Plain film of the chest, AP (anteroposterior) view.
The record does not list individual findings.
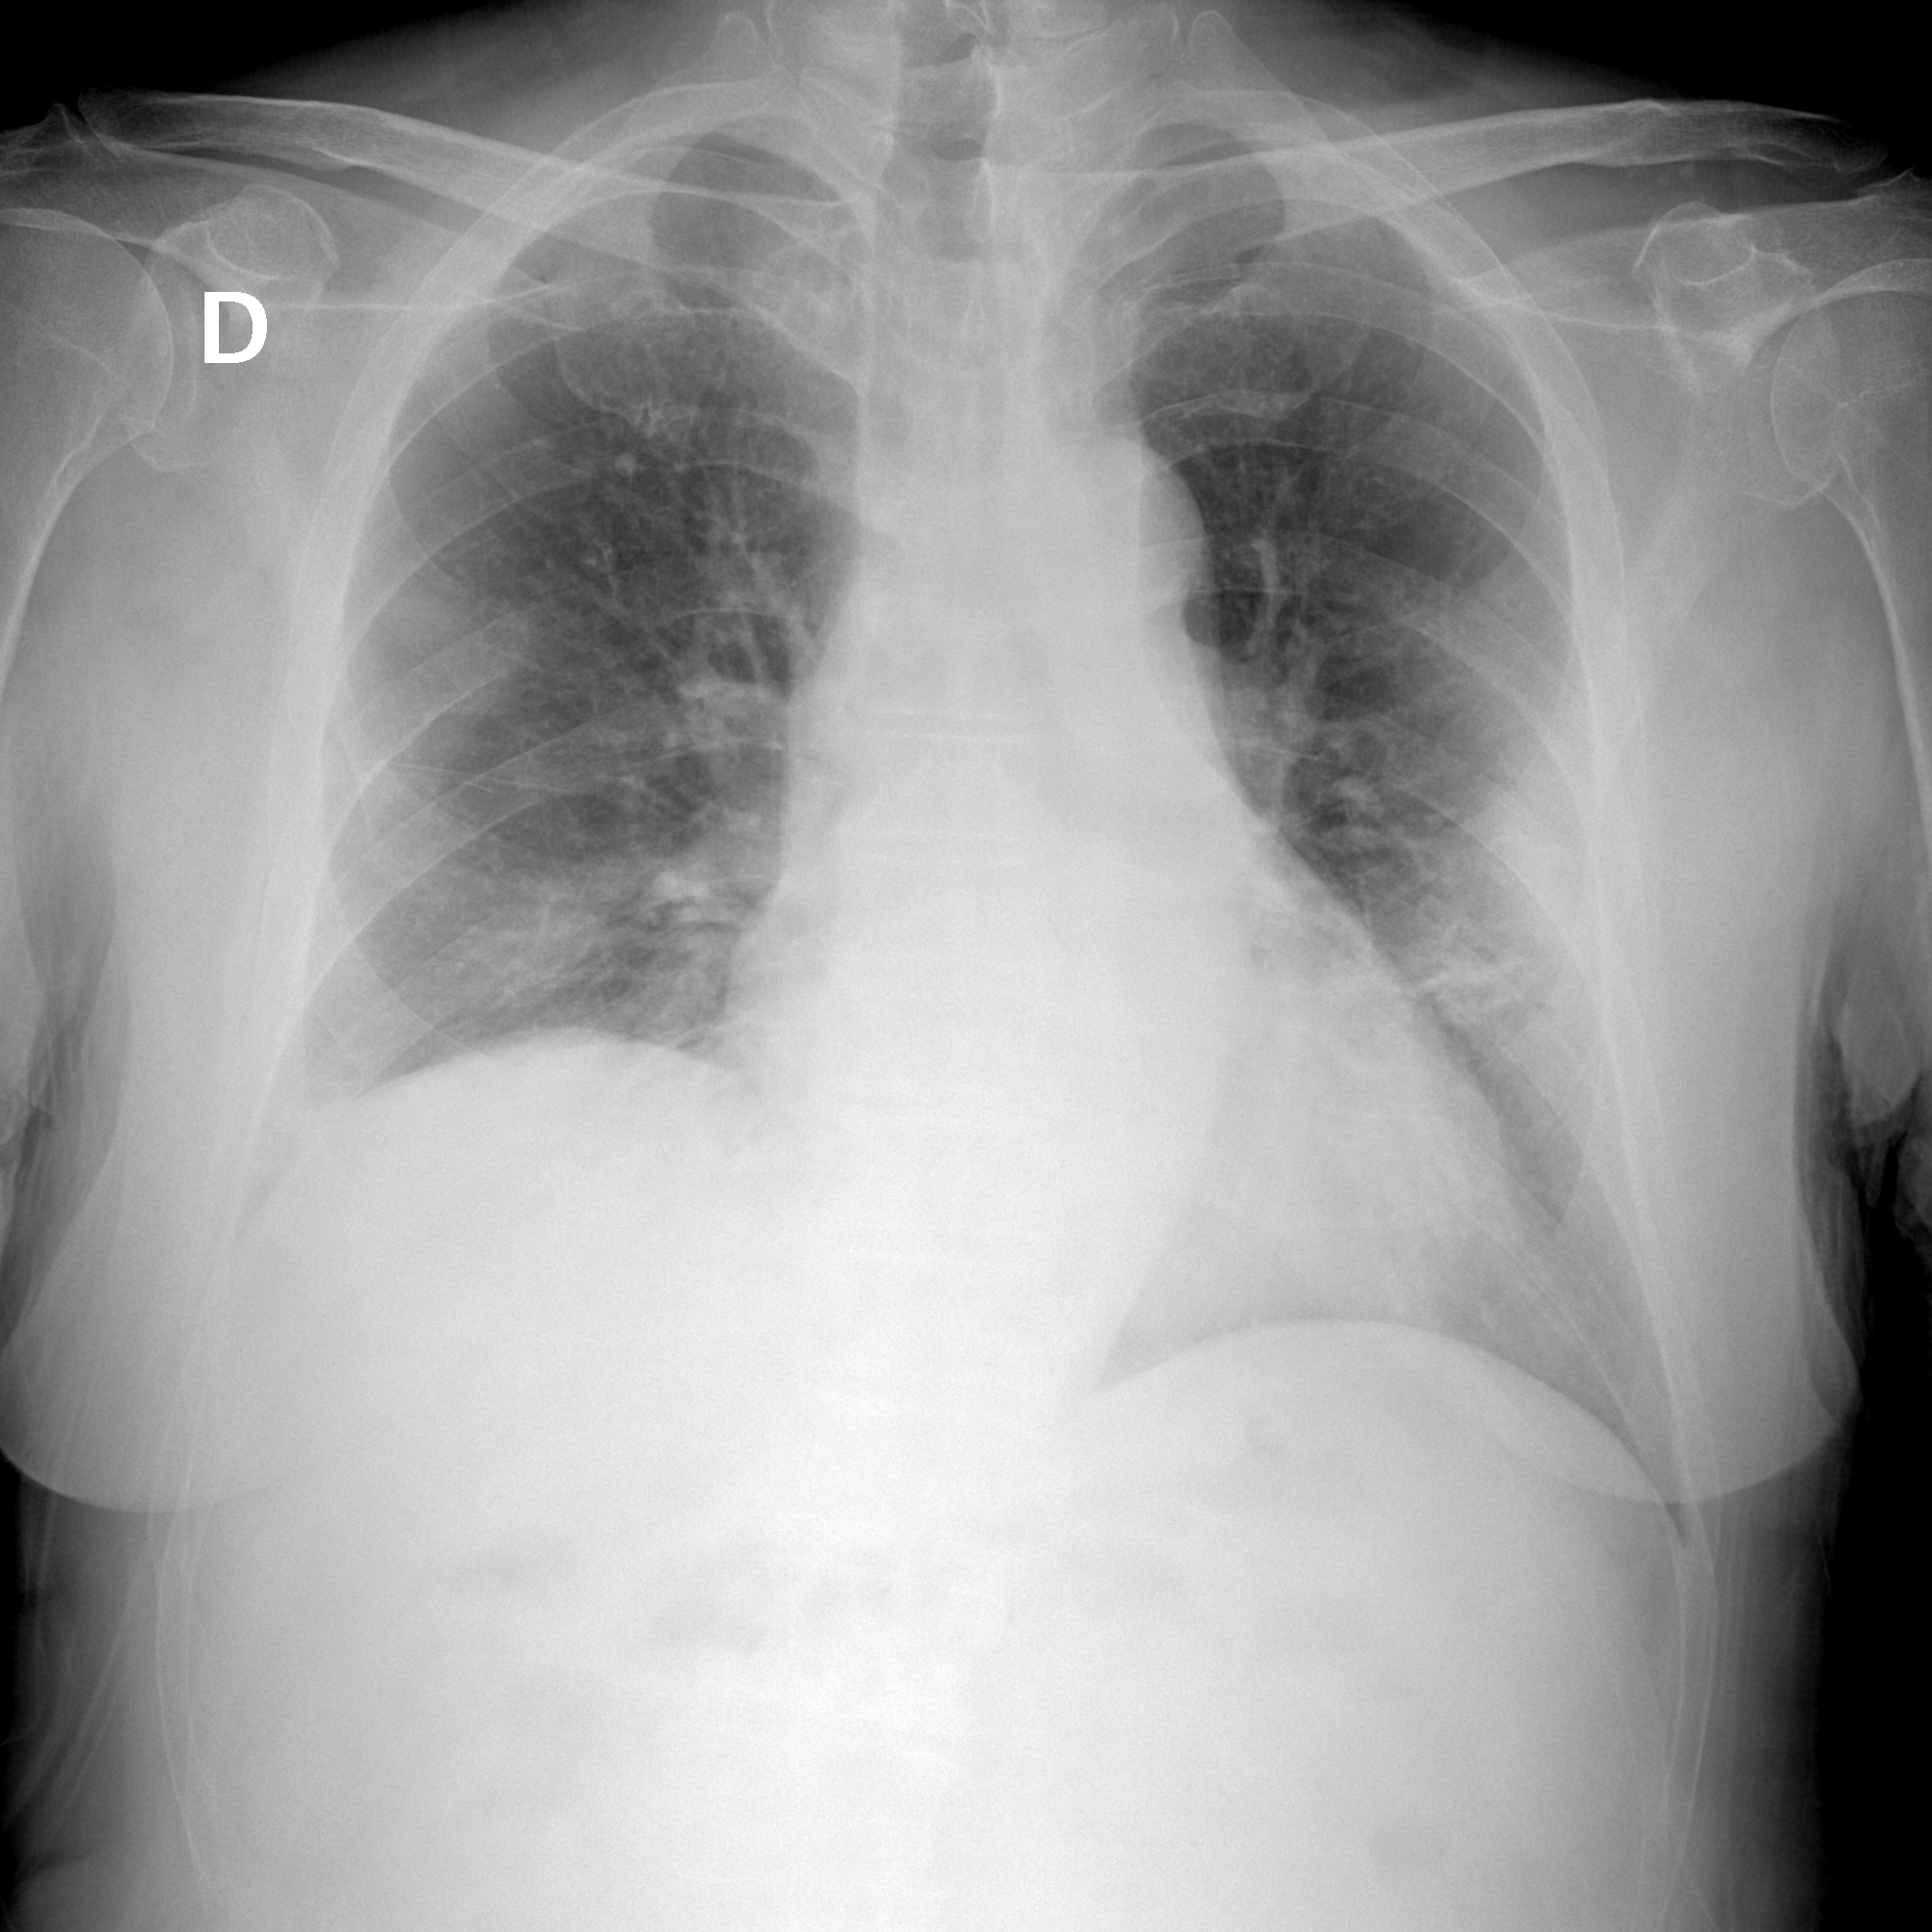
The patient tested positive for COVID-19 on a nasopharyngeal swab.